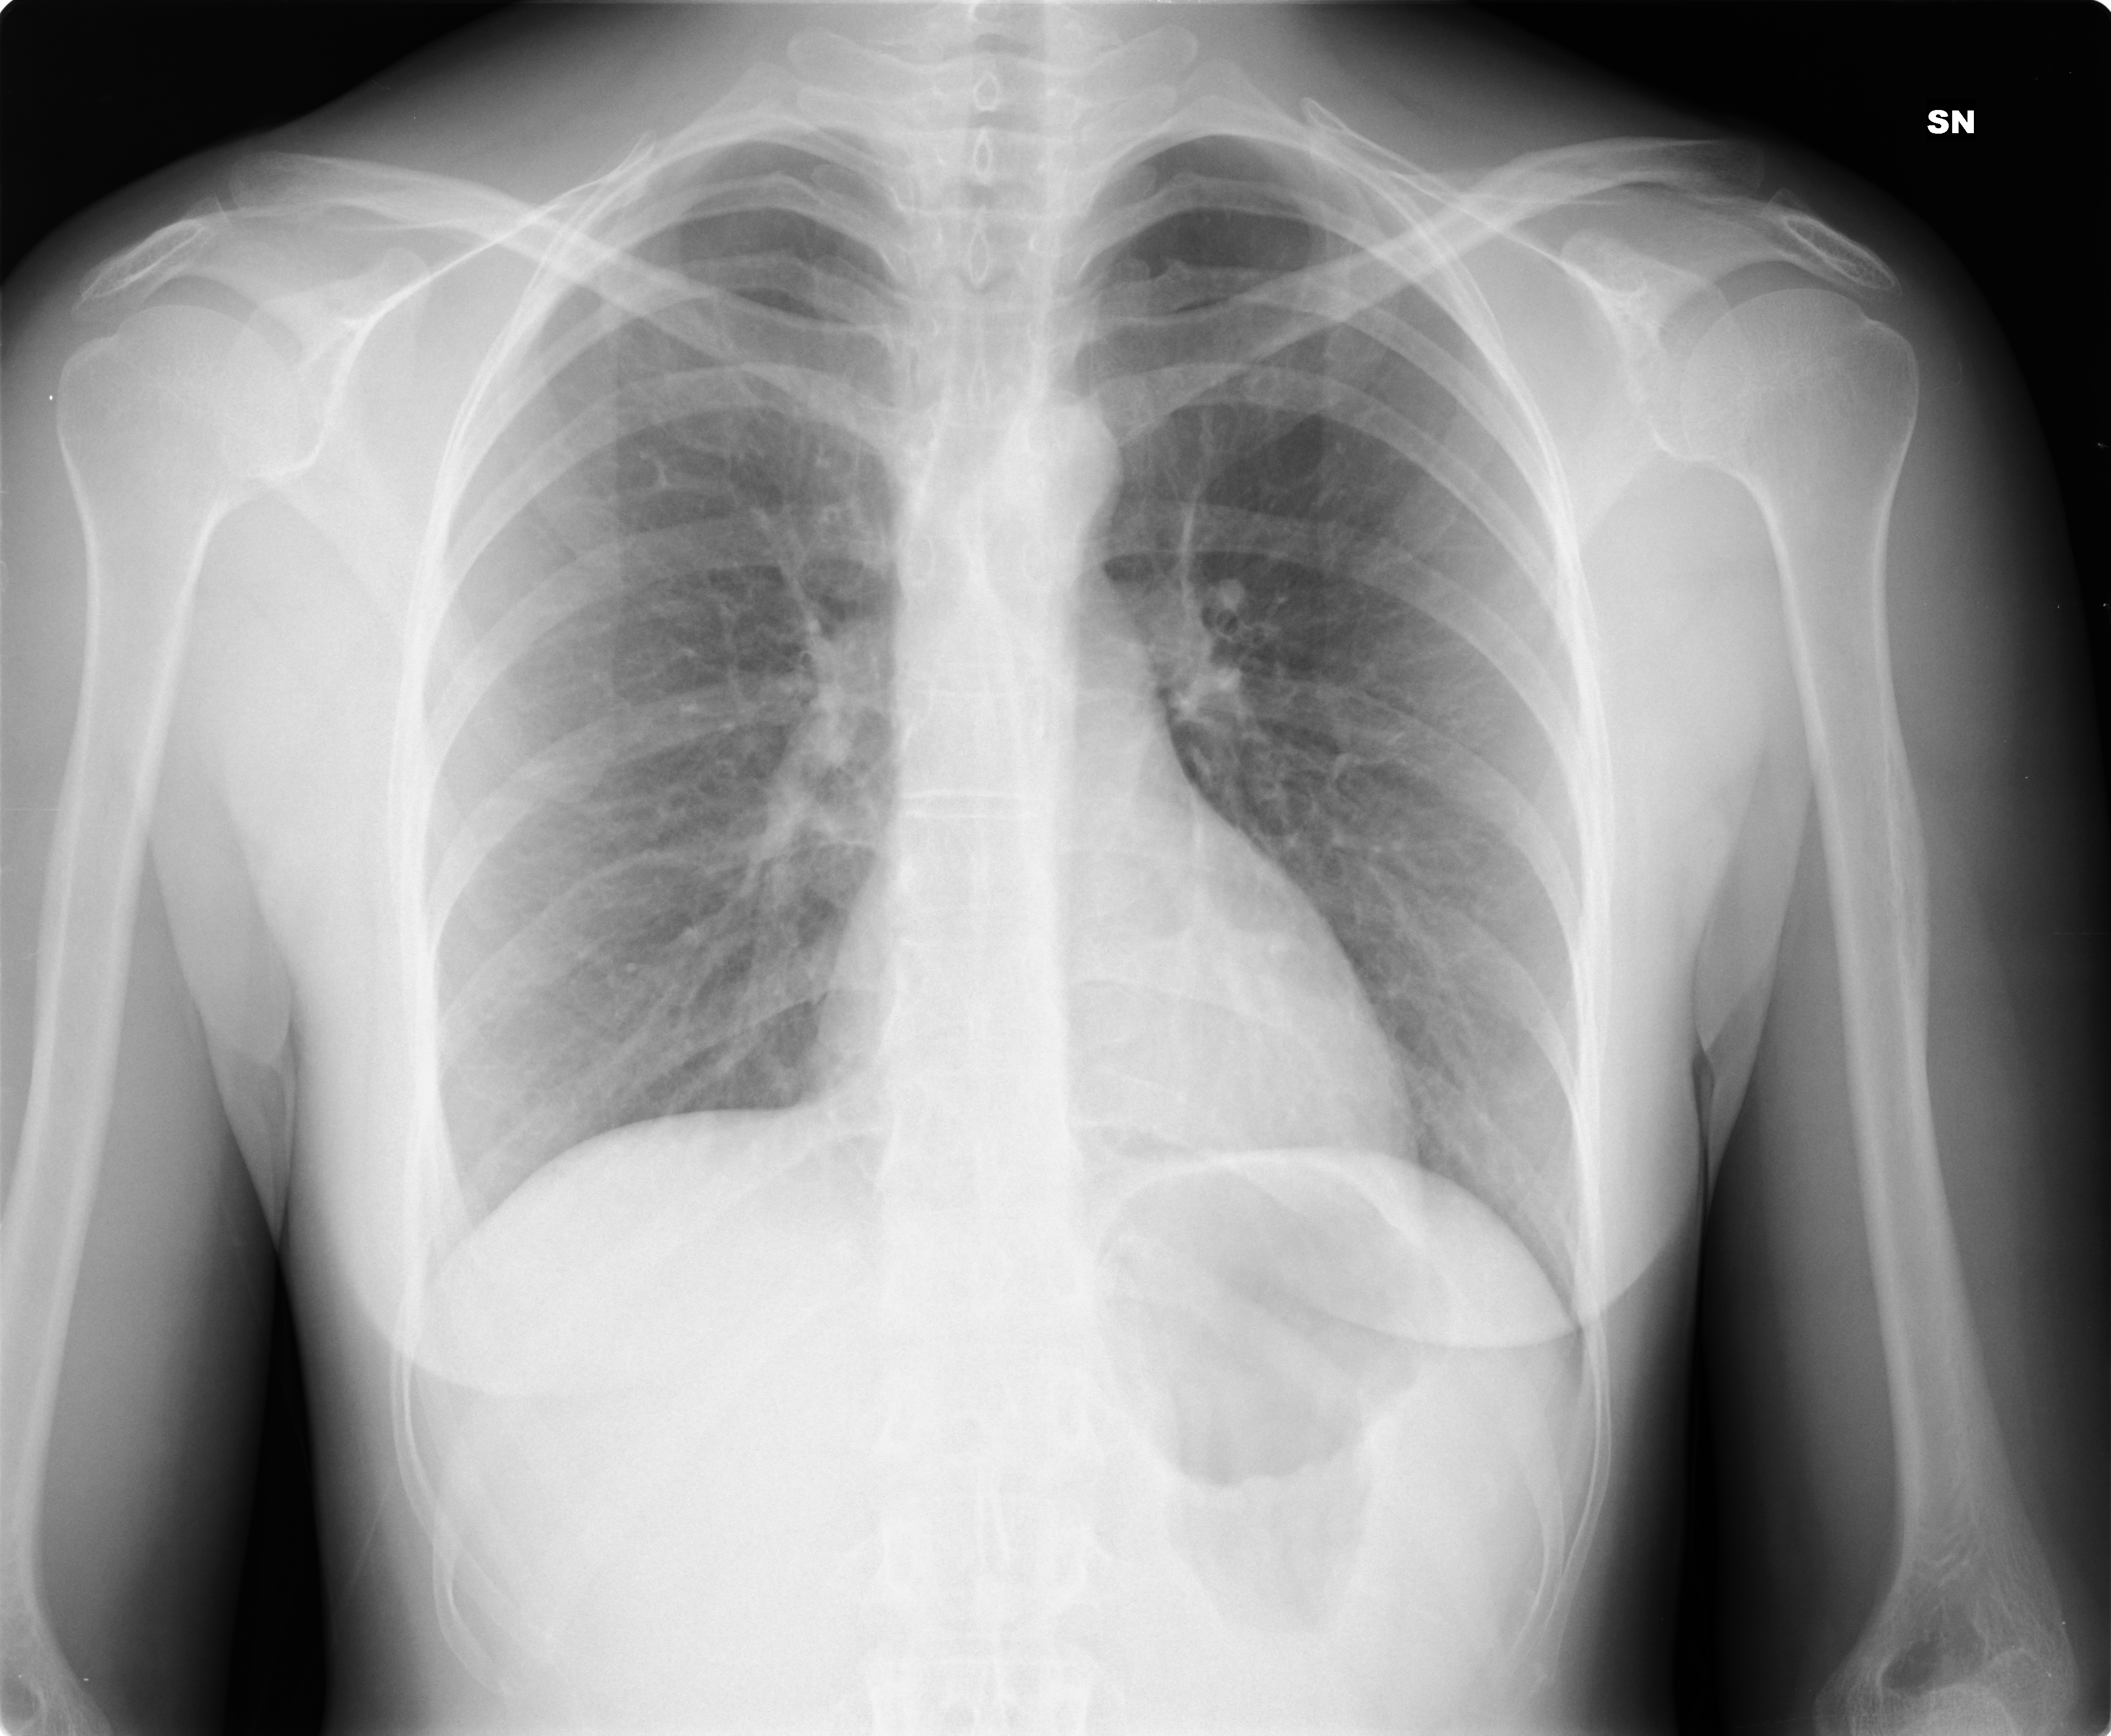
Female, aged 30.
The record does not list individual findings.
Chest X-ray (CXR).
Review by radiologists found no apparent lung pathology.
Laboratory testing of a nasopharyngeal swab was negative for SARS-CoV-2.